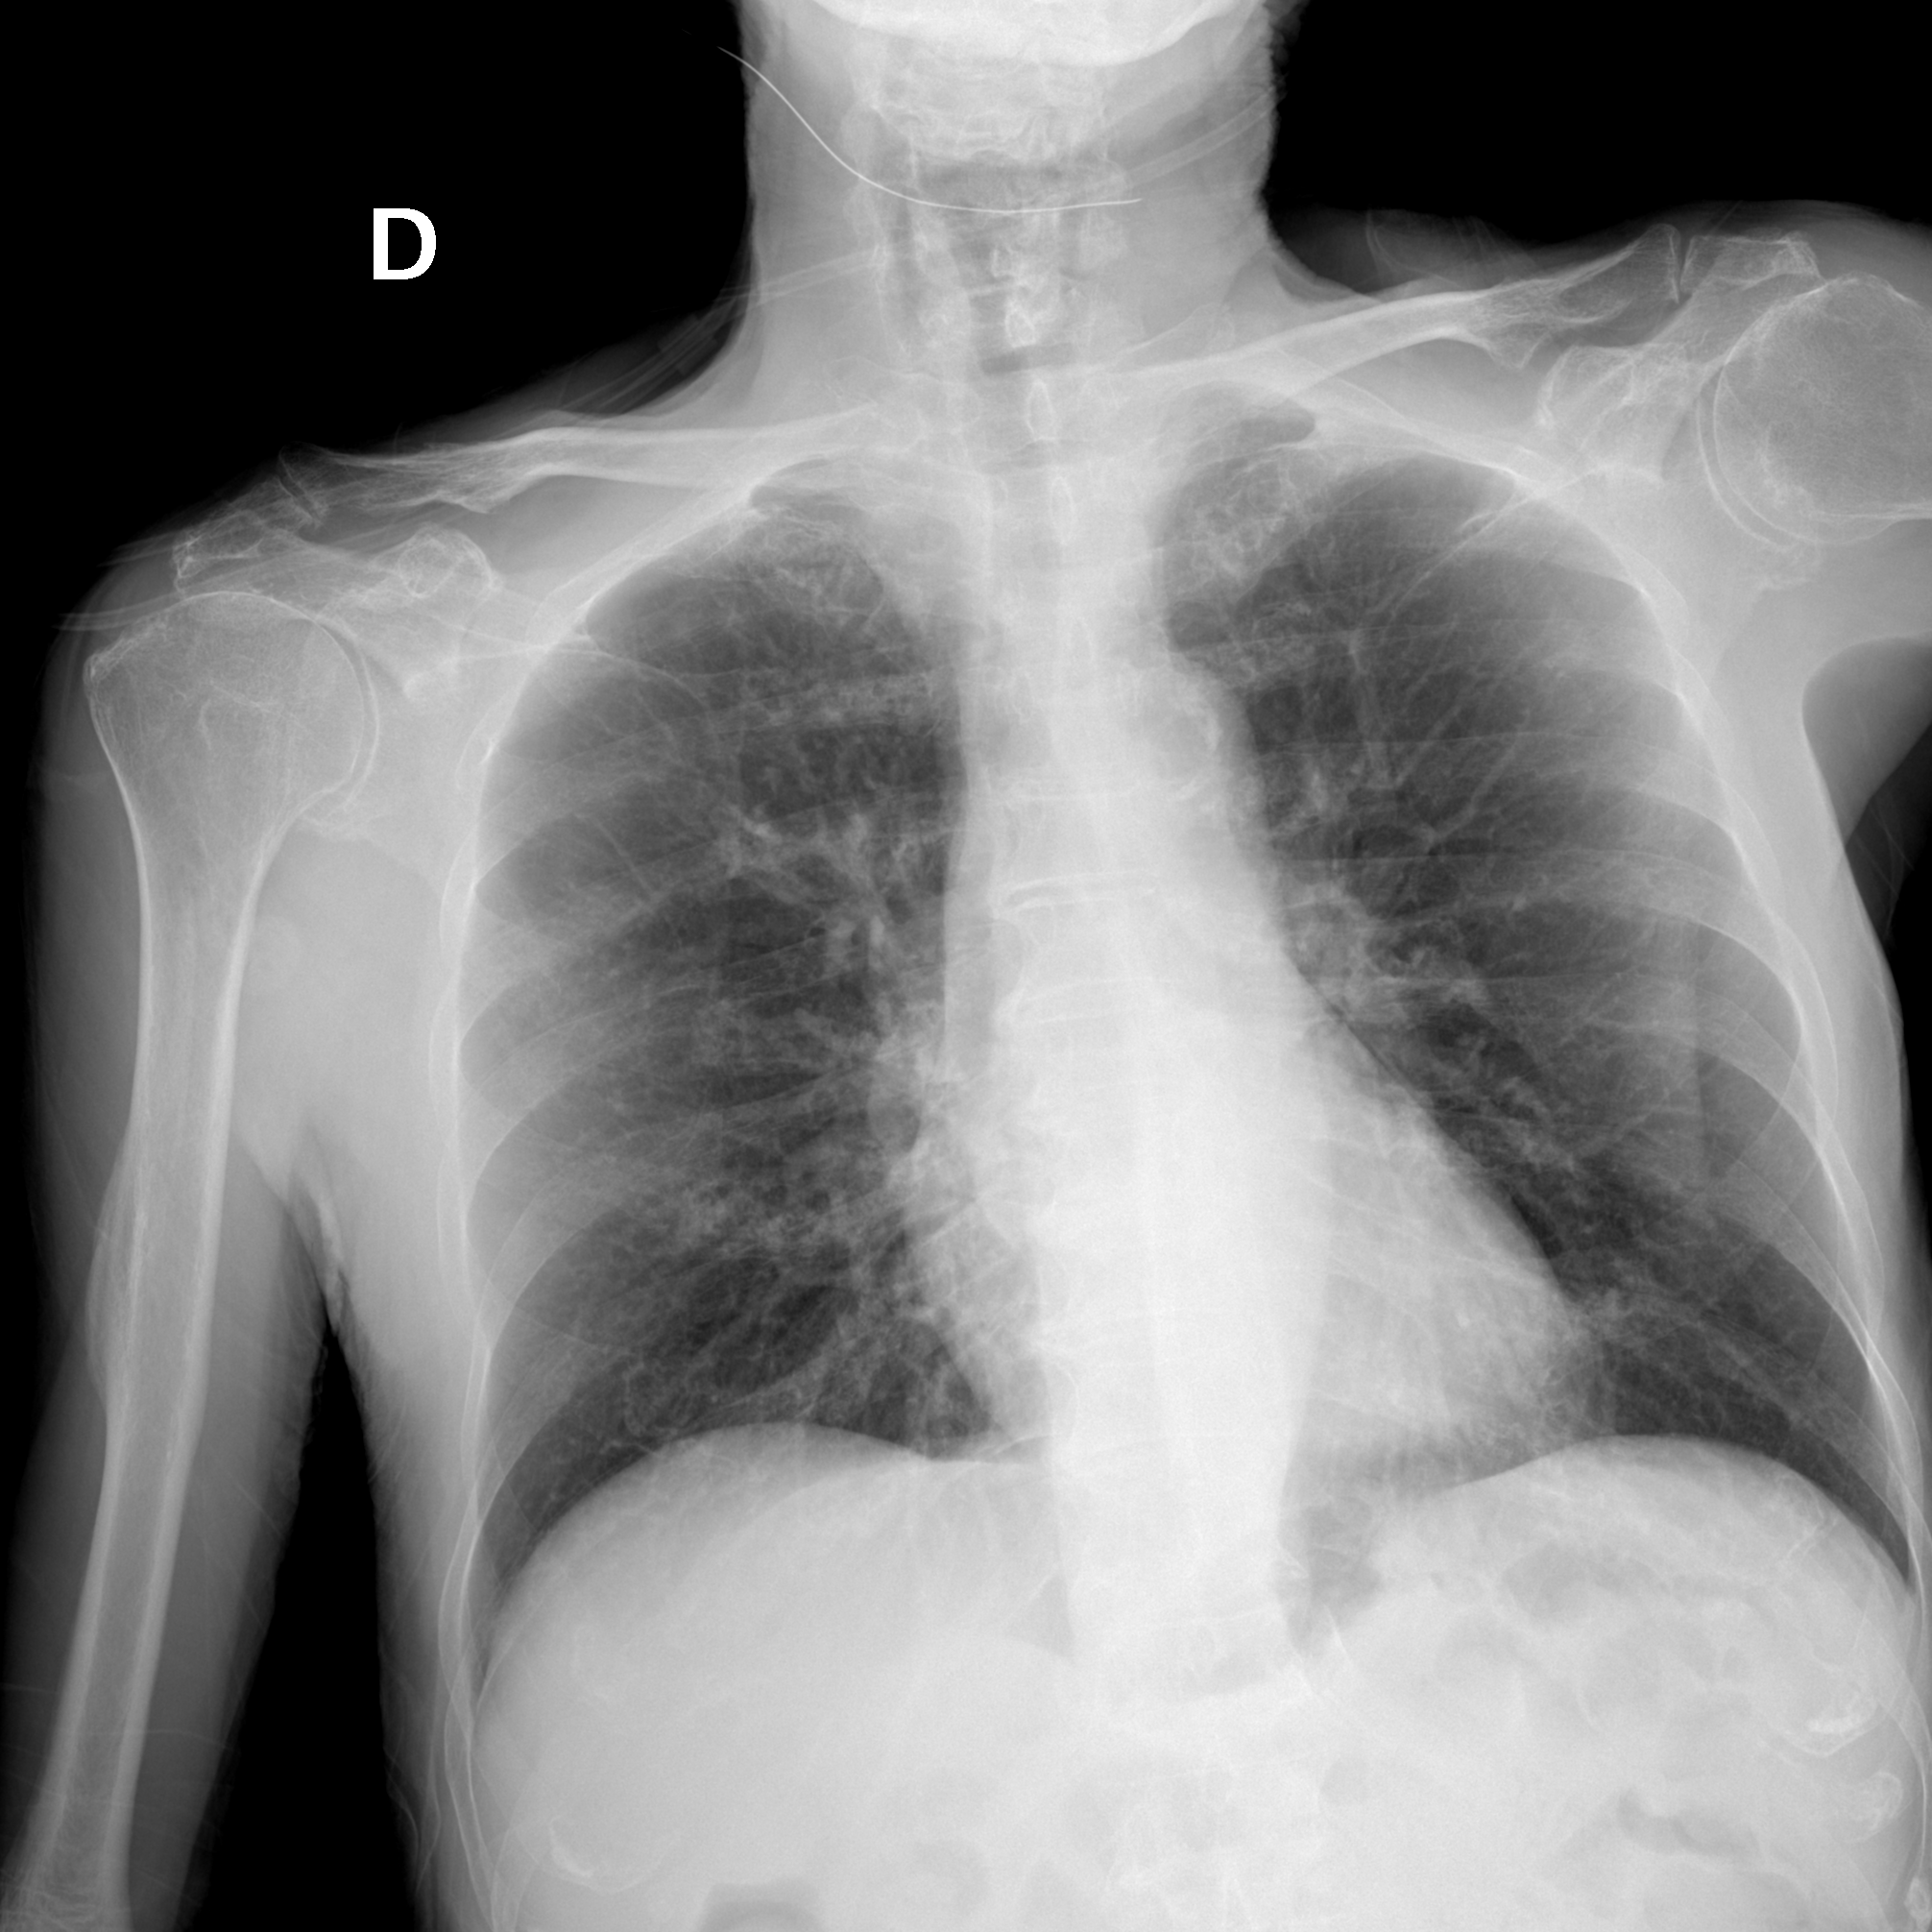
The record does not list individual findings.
Examination: chest radiograph
Projection: AP (anteroposterior)
COVID-19 swab: positive (virus detected)